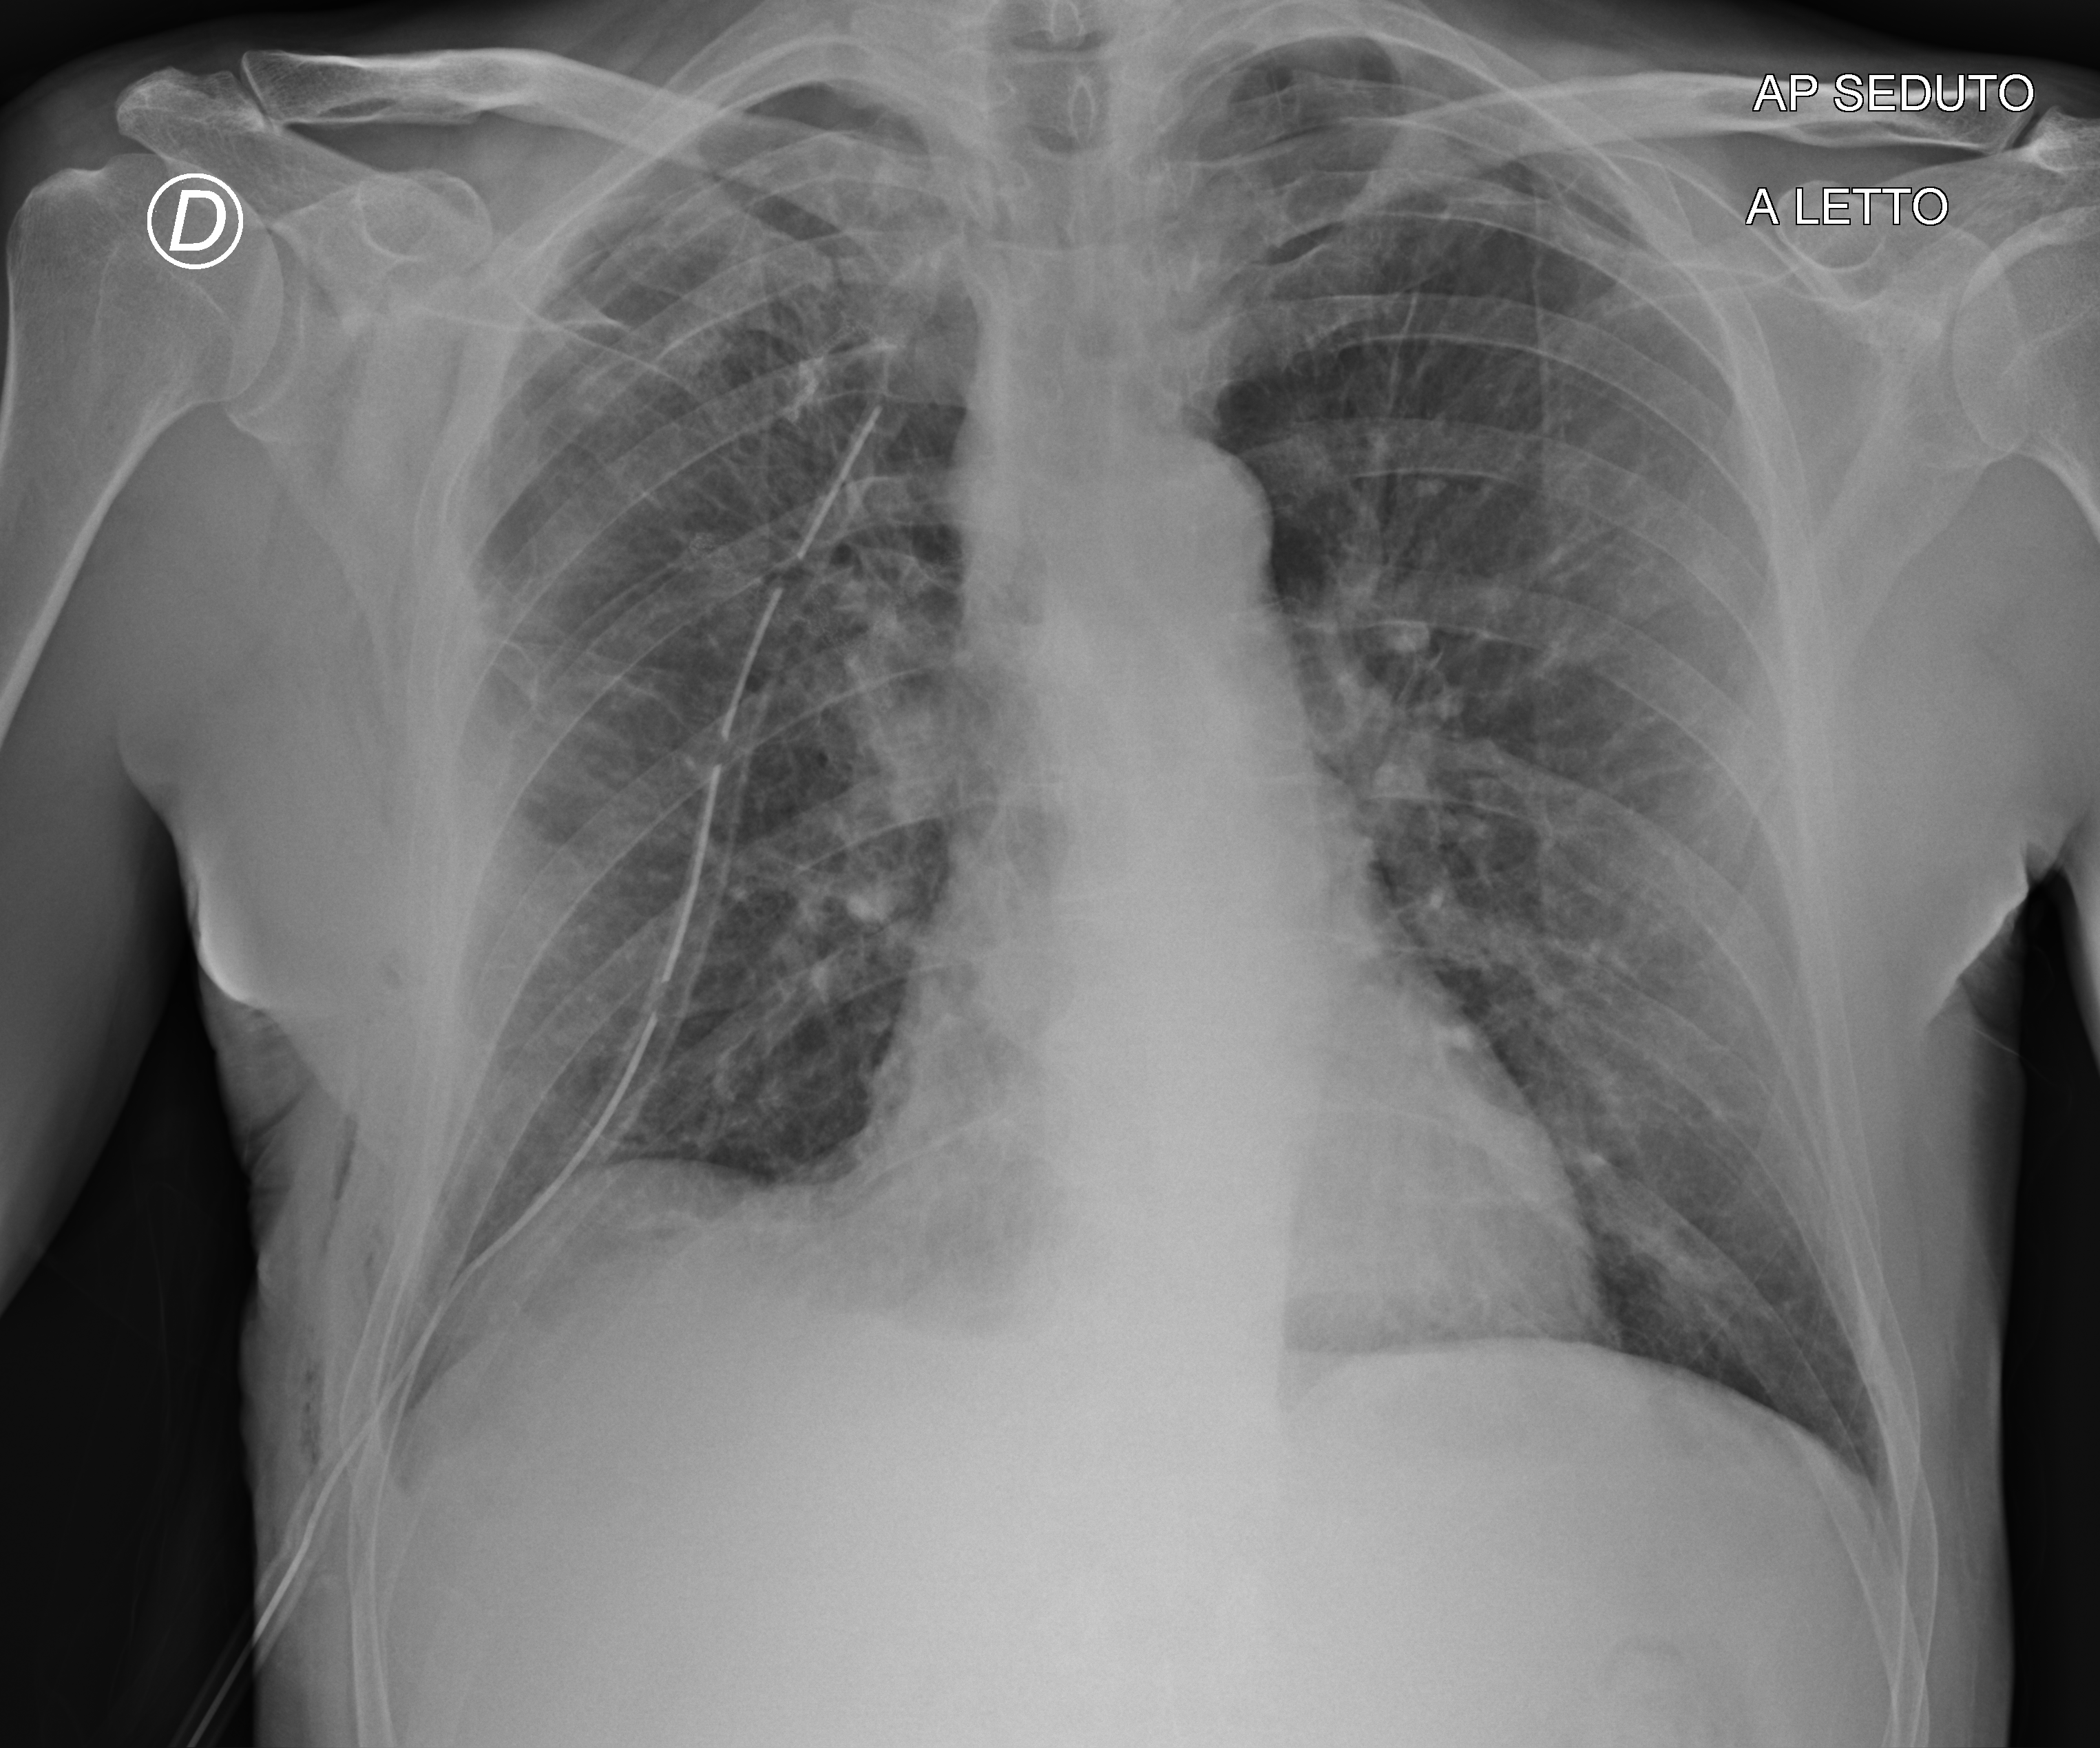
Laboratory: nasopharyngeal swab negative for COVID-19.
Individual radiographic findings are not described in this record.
Examination: chest radiograph, single AP view.
A radiological abnormality was recorded.